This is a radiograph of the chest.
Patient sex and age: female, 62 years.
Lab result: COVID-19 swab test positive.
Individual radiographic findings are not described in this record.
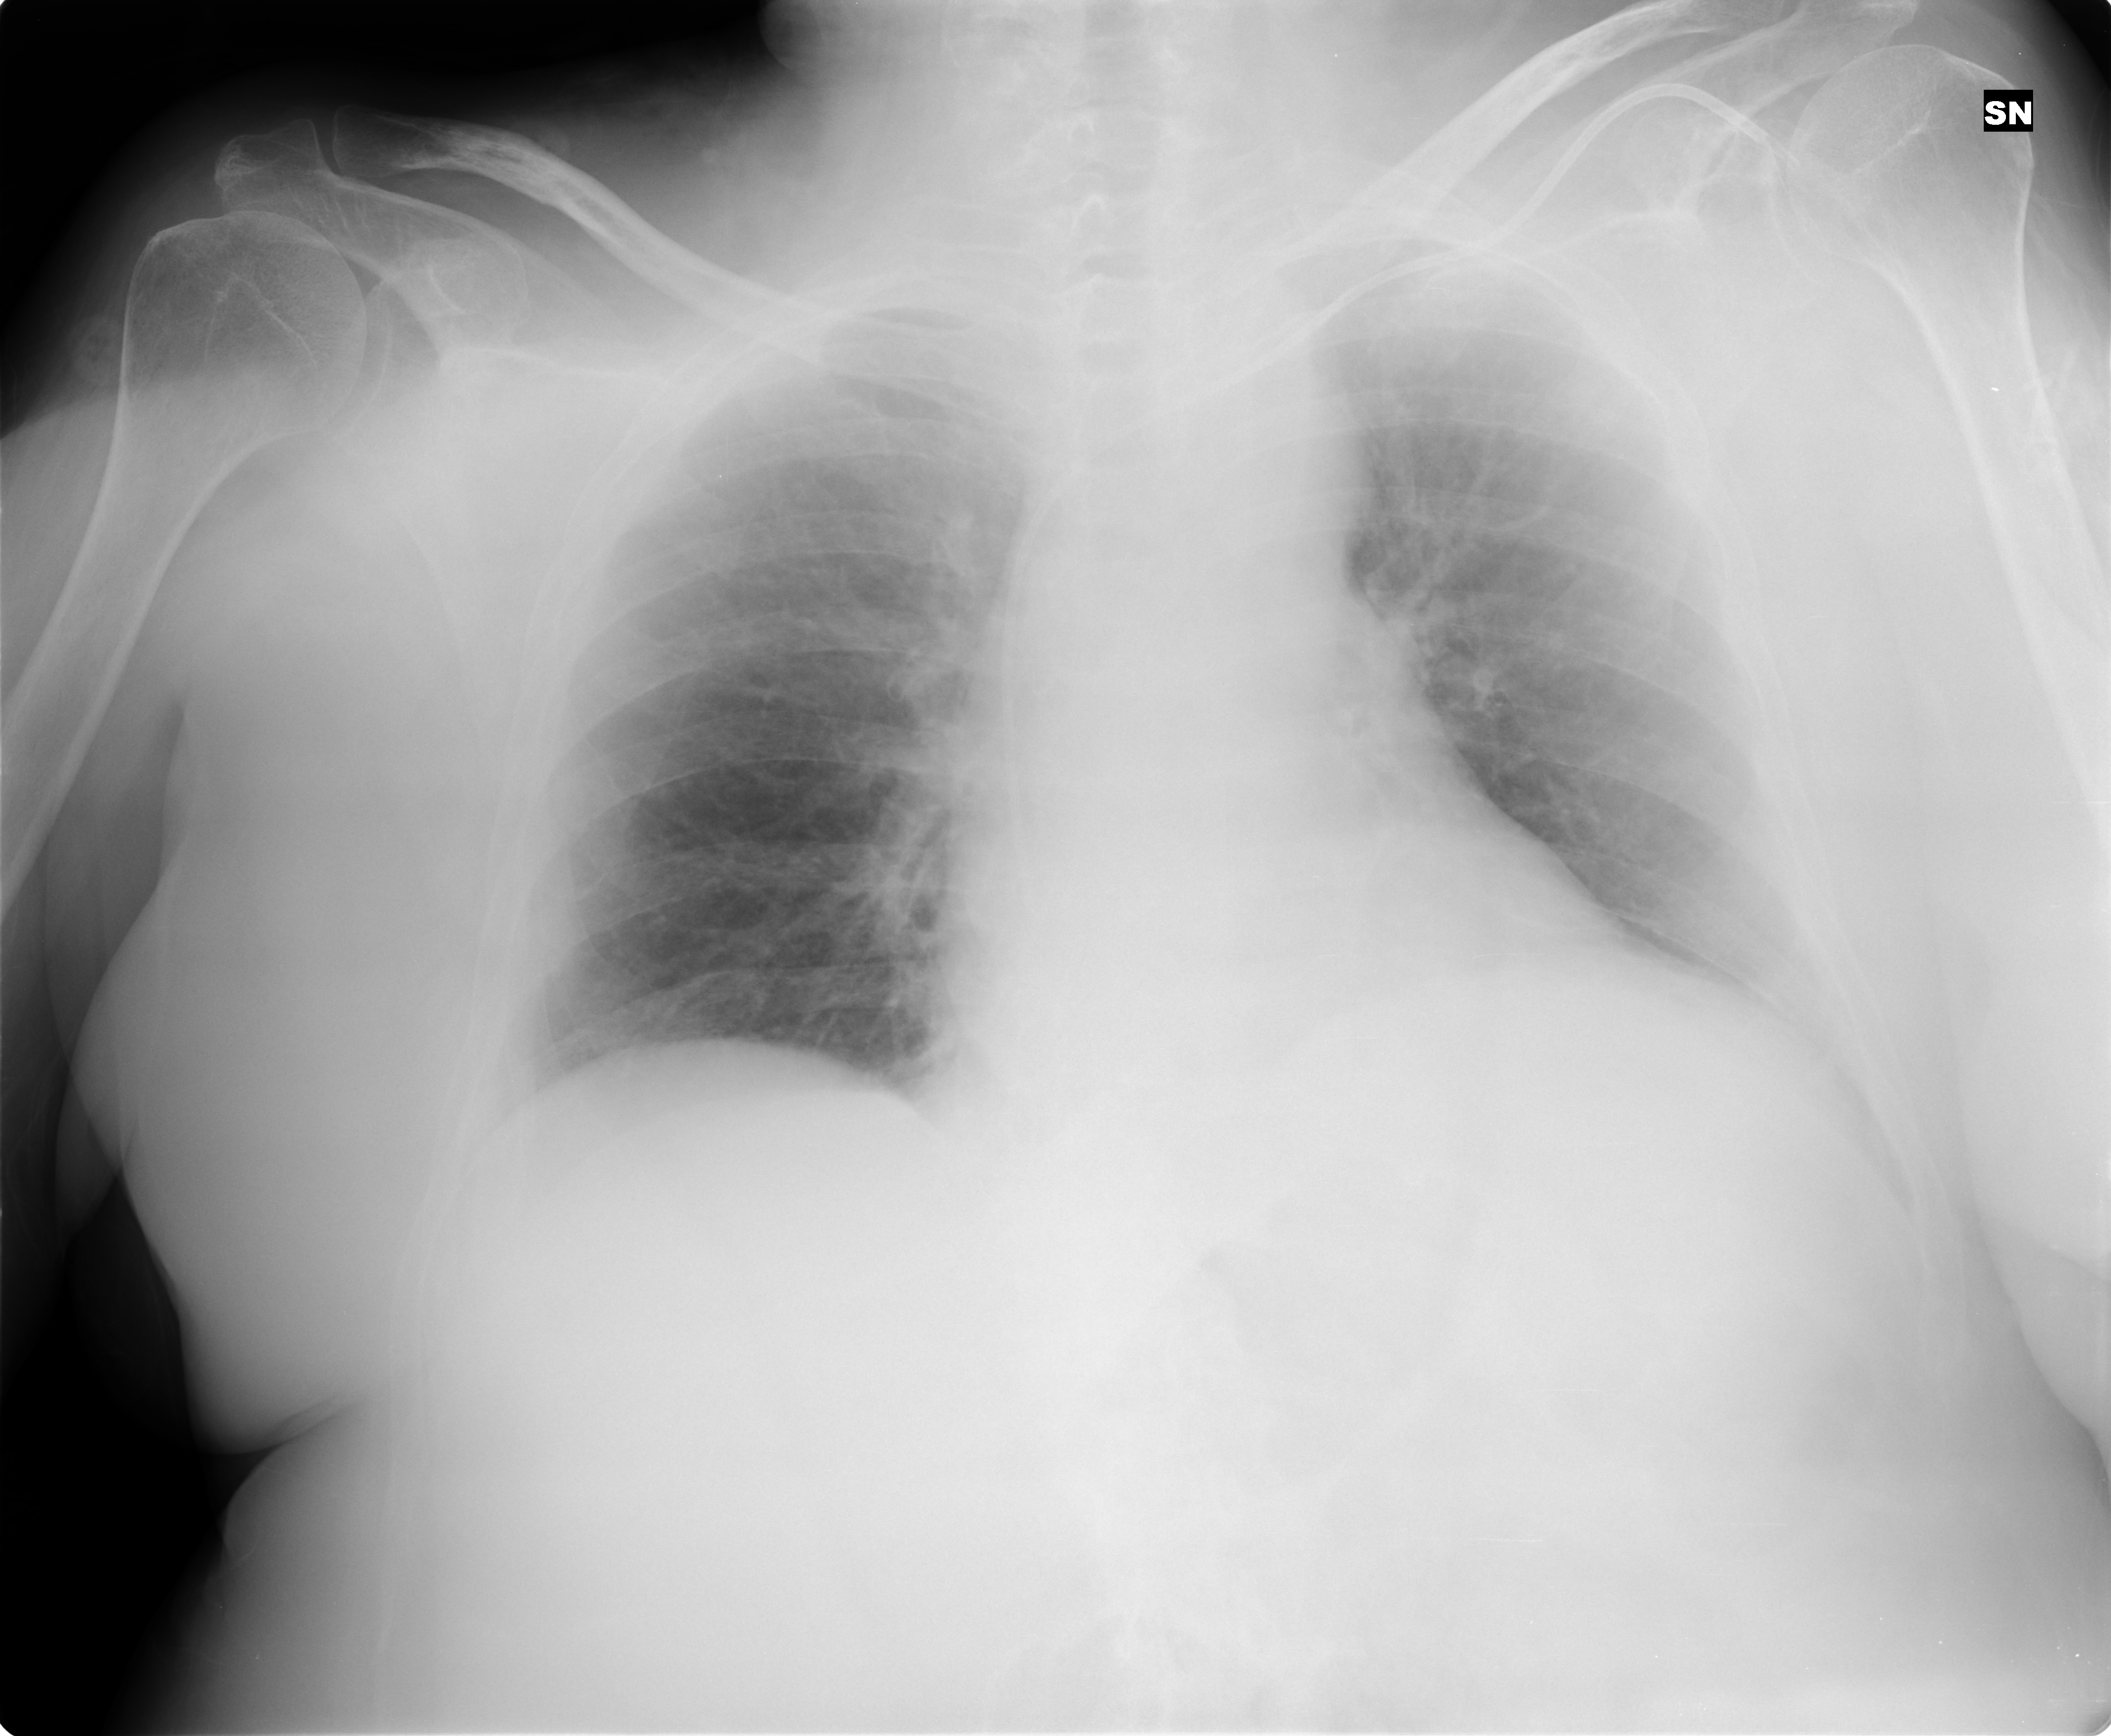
Review by radiologists found no apparent lung pathology.